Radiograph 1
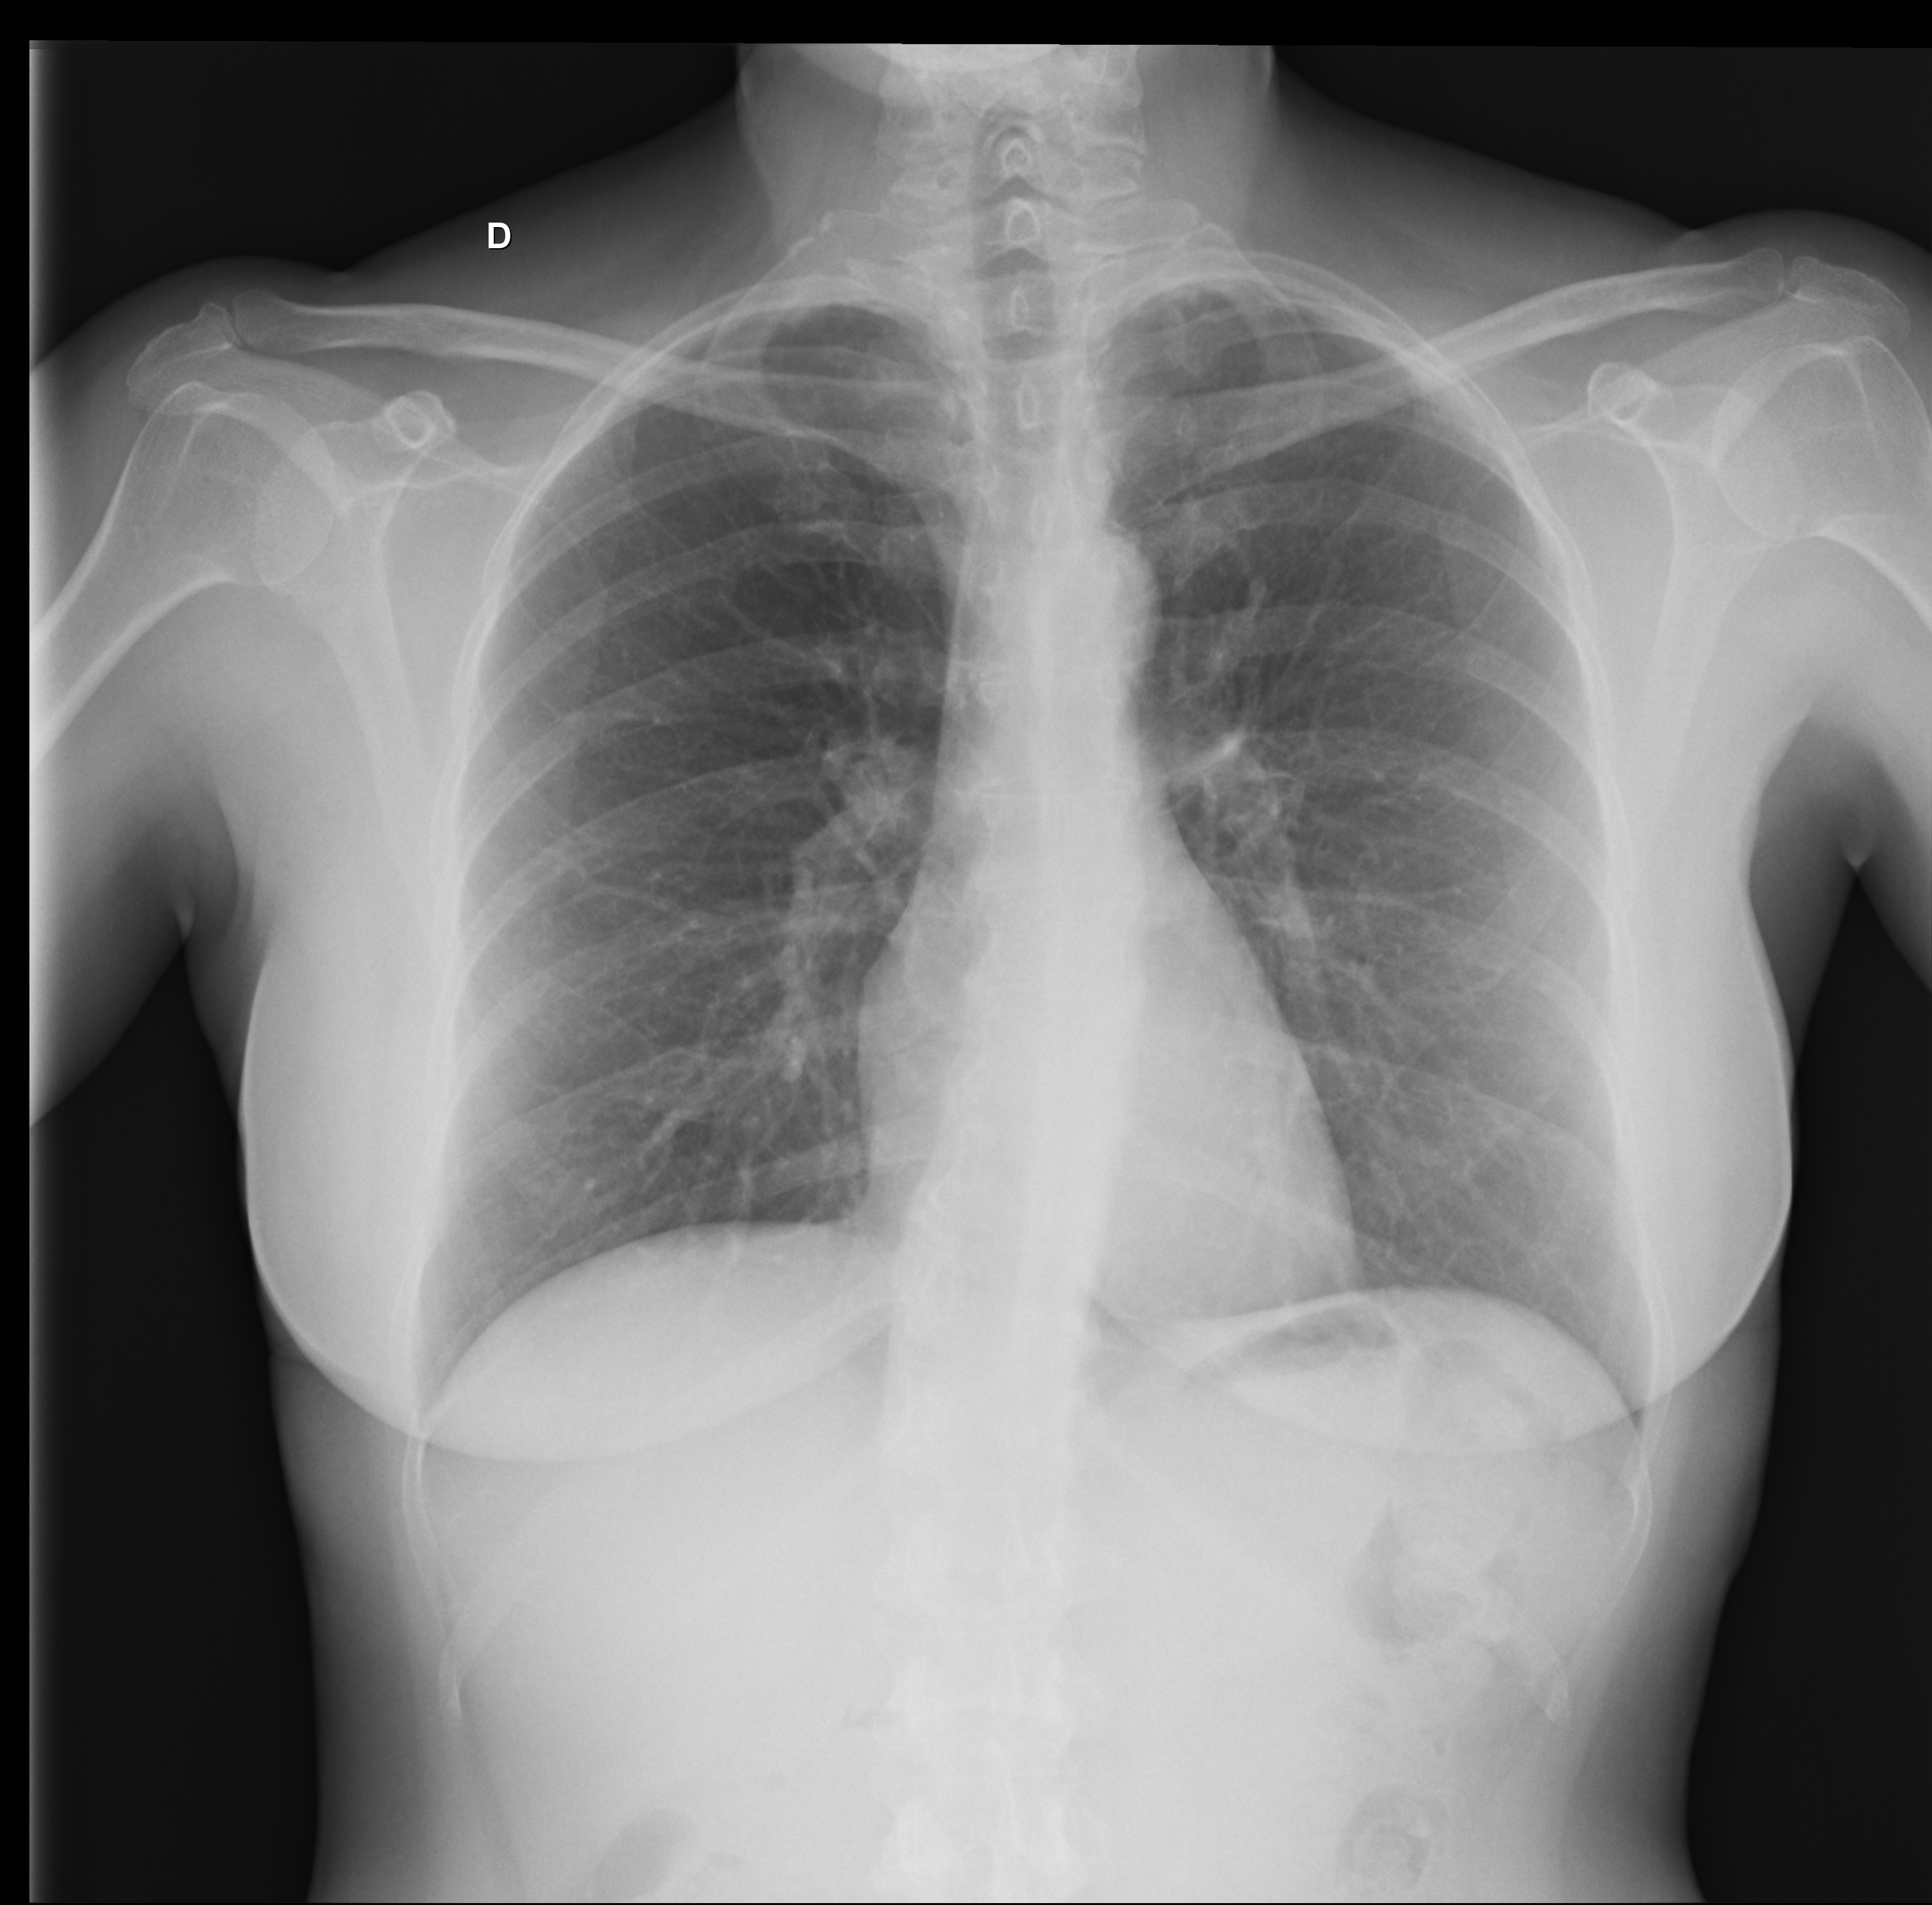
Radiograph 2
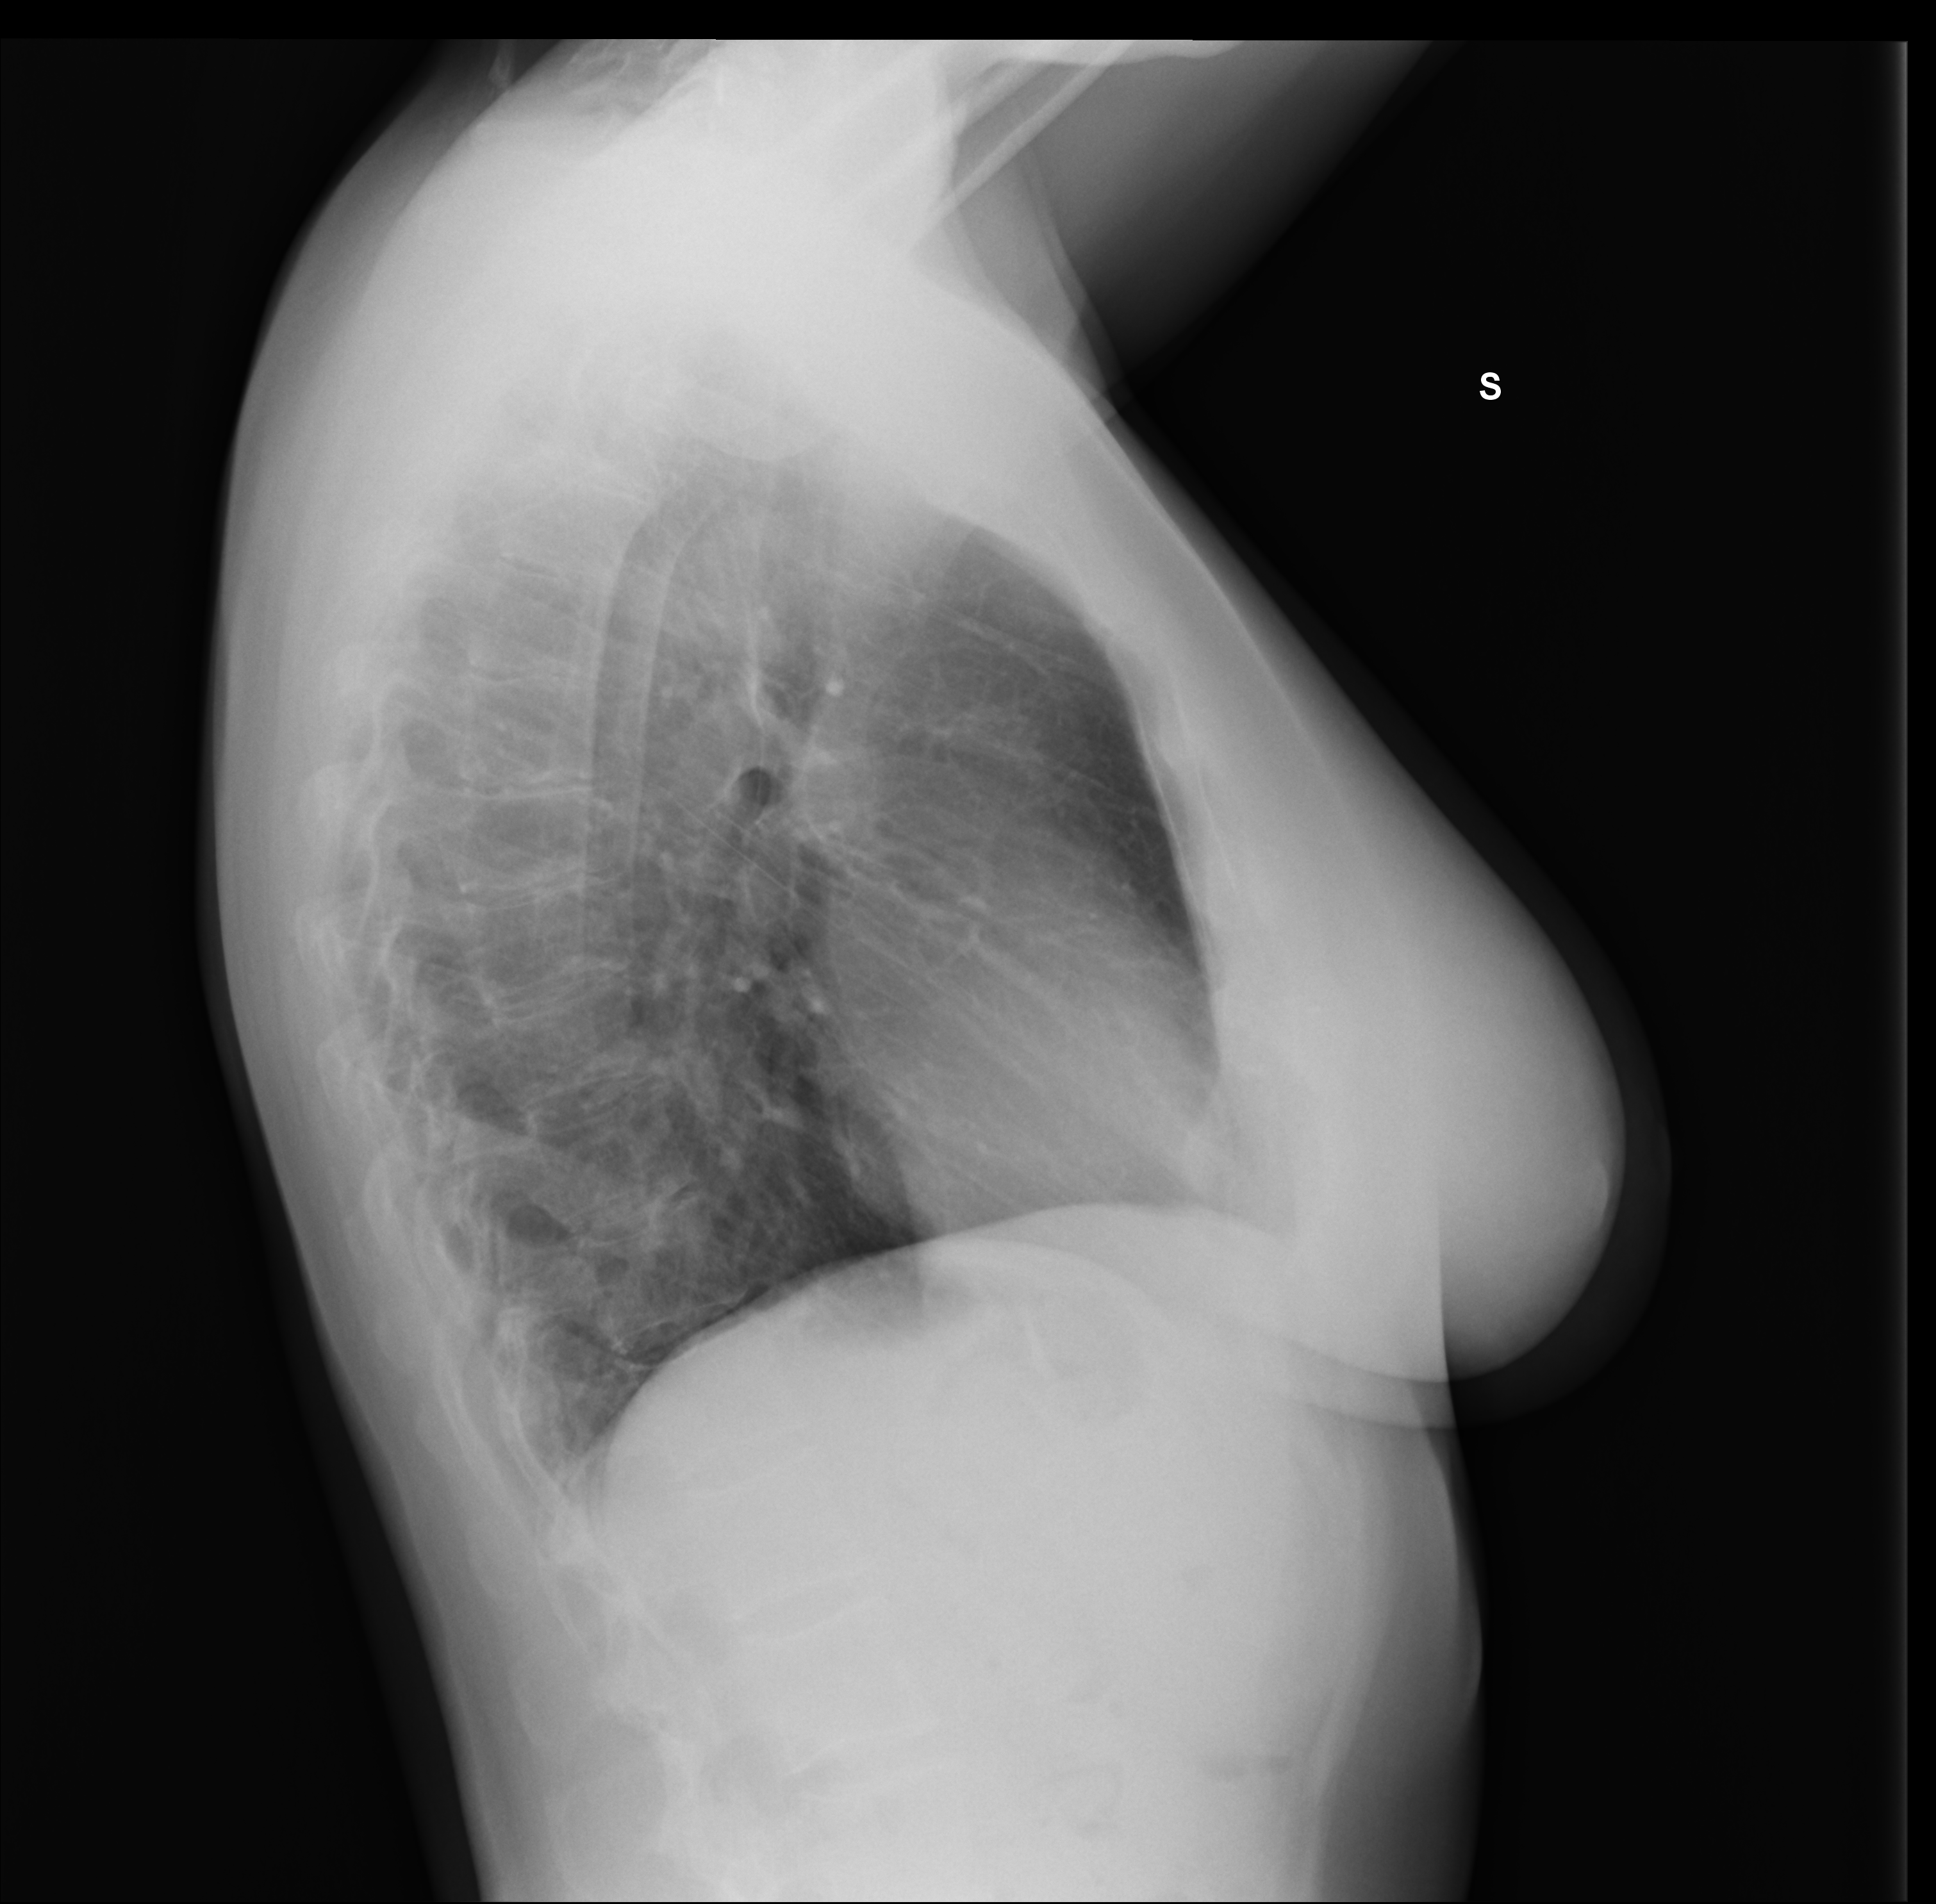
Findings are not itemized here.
Two chest films of the same patient: PA (Radiograph 1), lateral (Radiograph 2).
LABORATORY (SARS-CoV-2, nasopharyngeal swab):
Negative (virus not detected).
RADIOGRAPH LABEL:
No apparent lung pathology.